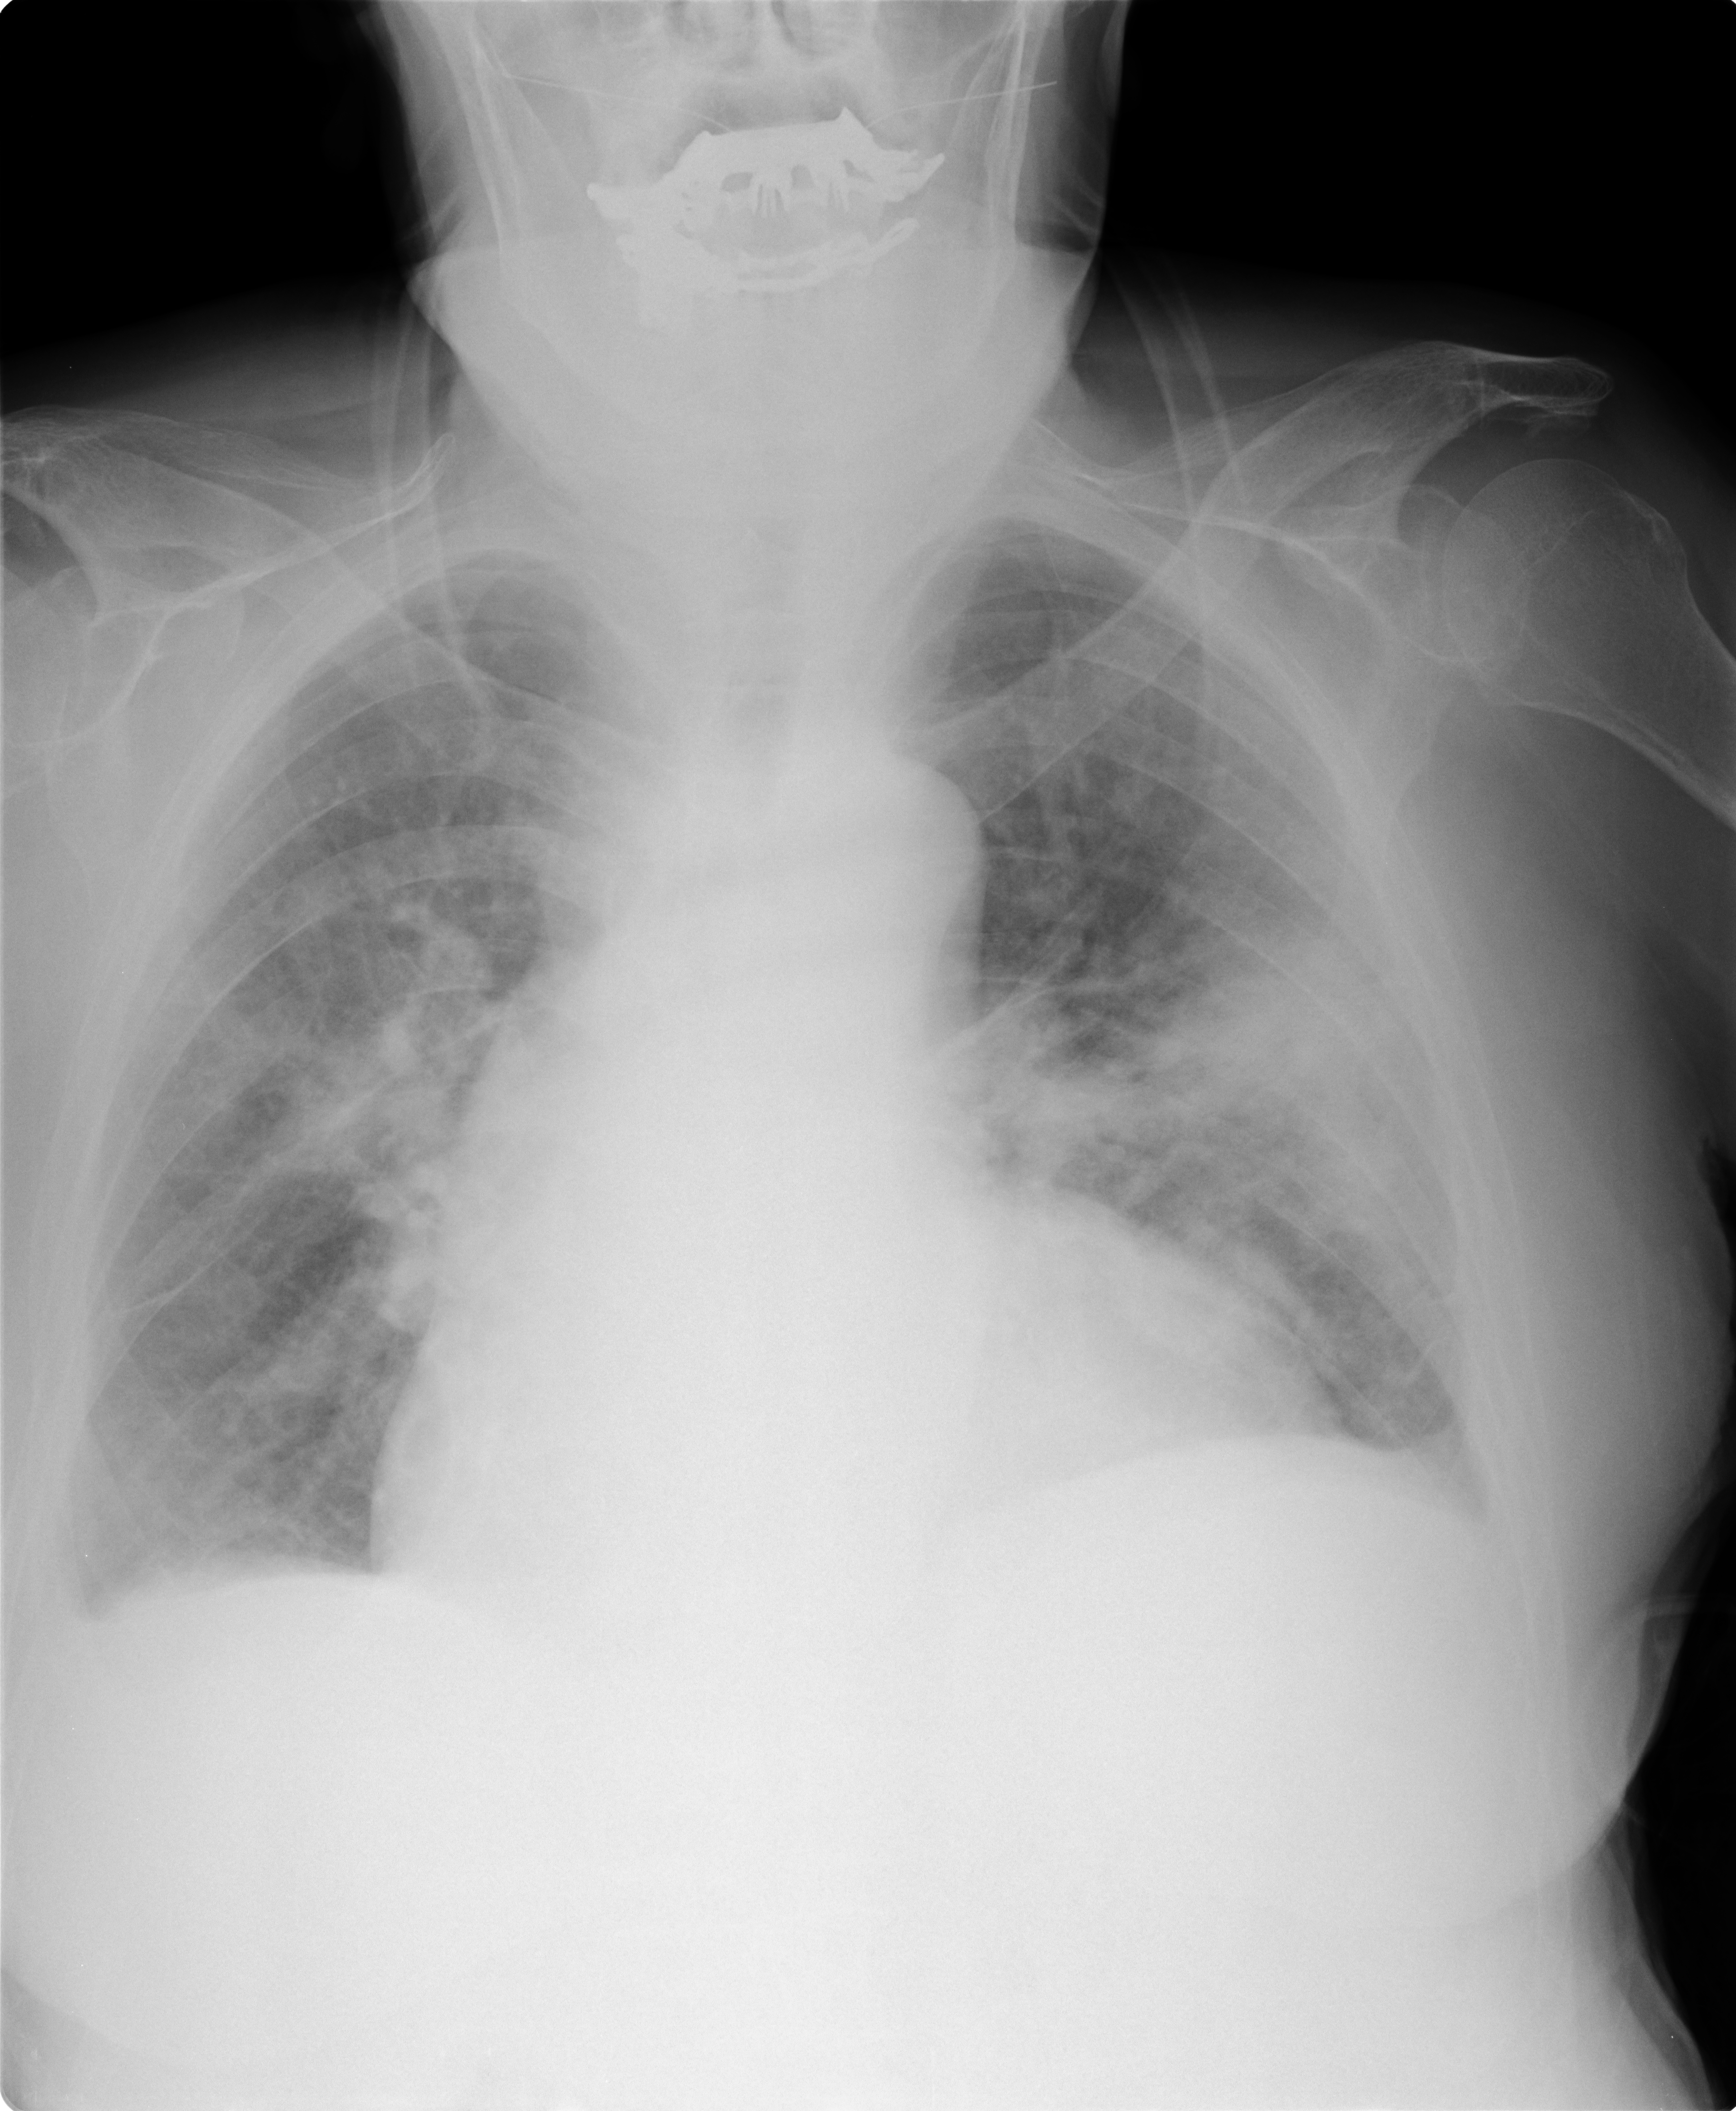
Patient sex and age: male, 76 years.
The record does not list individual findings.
Radiograph of the thorax.
The patient's COVID-19 swab test came back positive.
A radiological abnormality was recorded on review by radiologists.